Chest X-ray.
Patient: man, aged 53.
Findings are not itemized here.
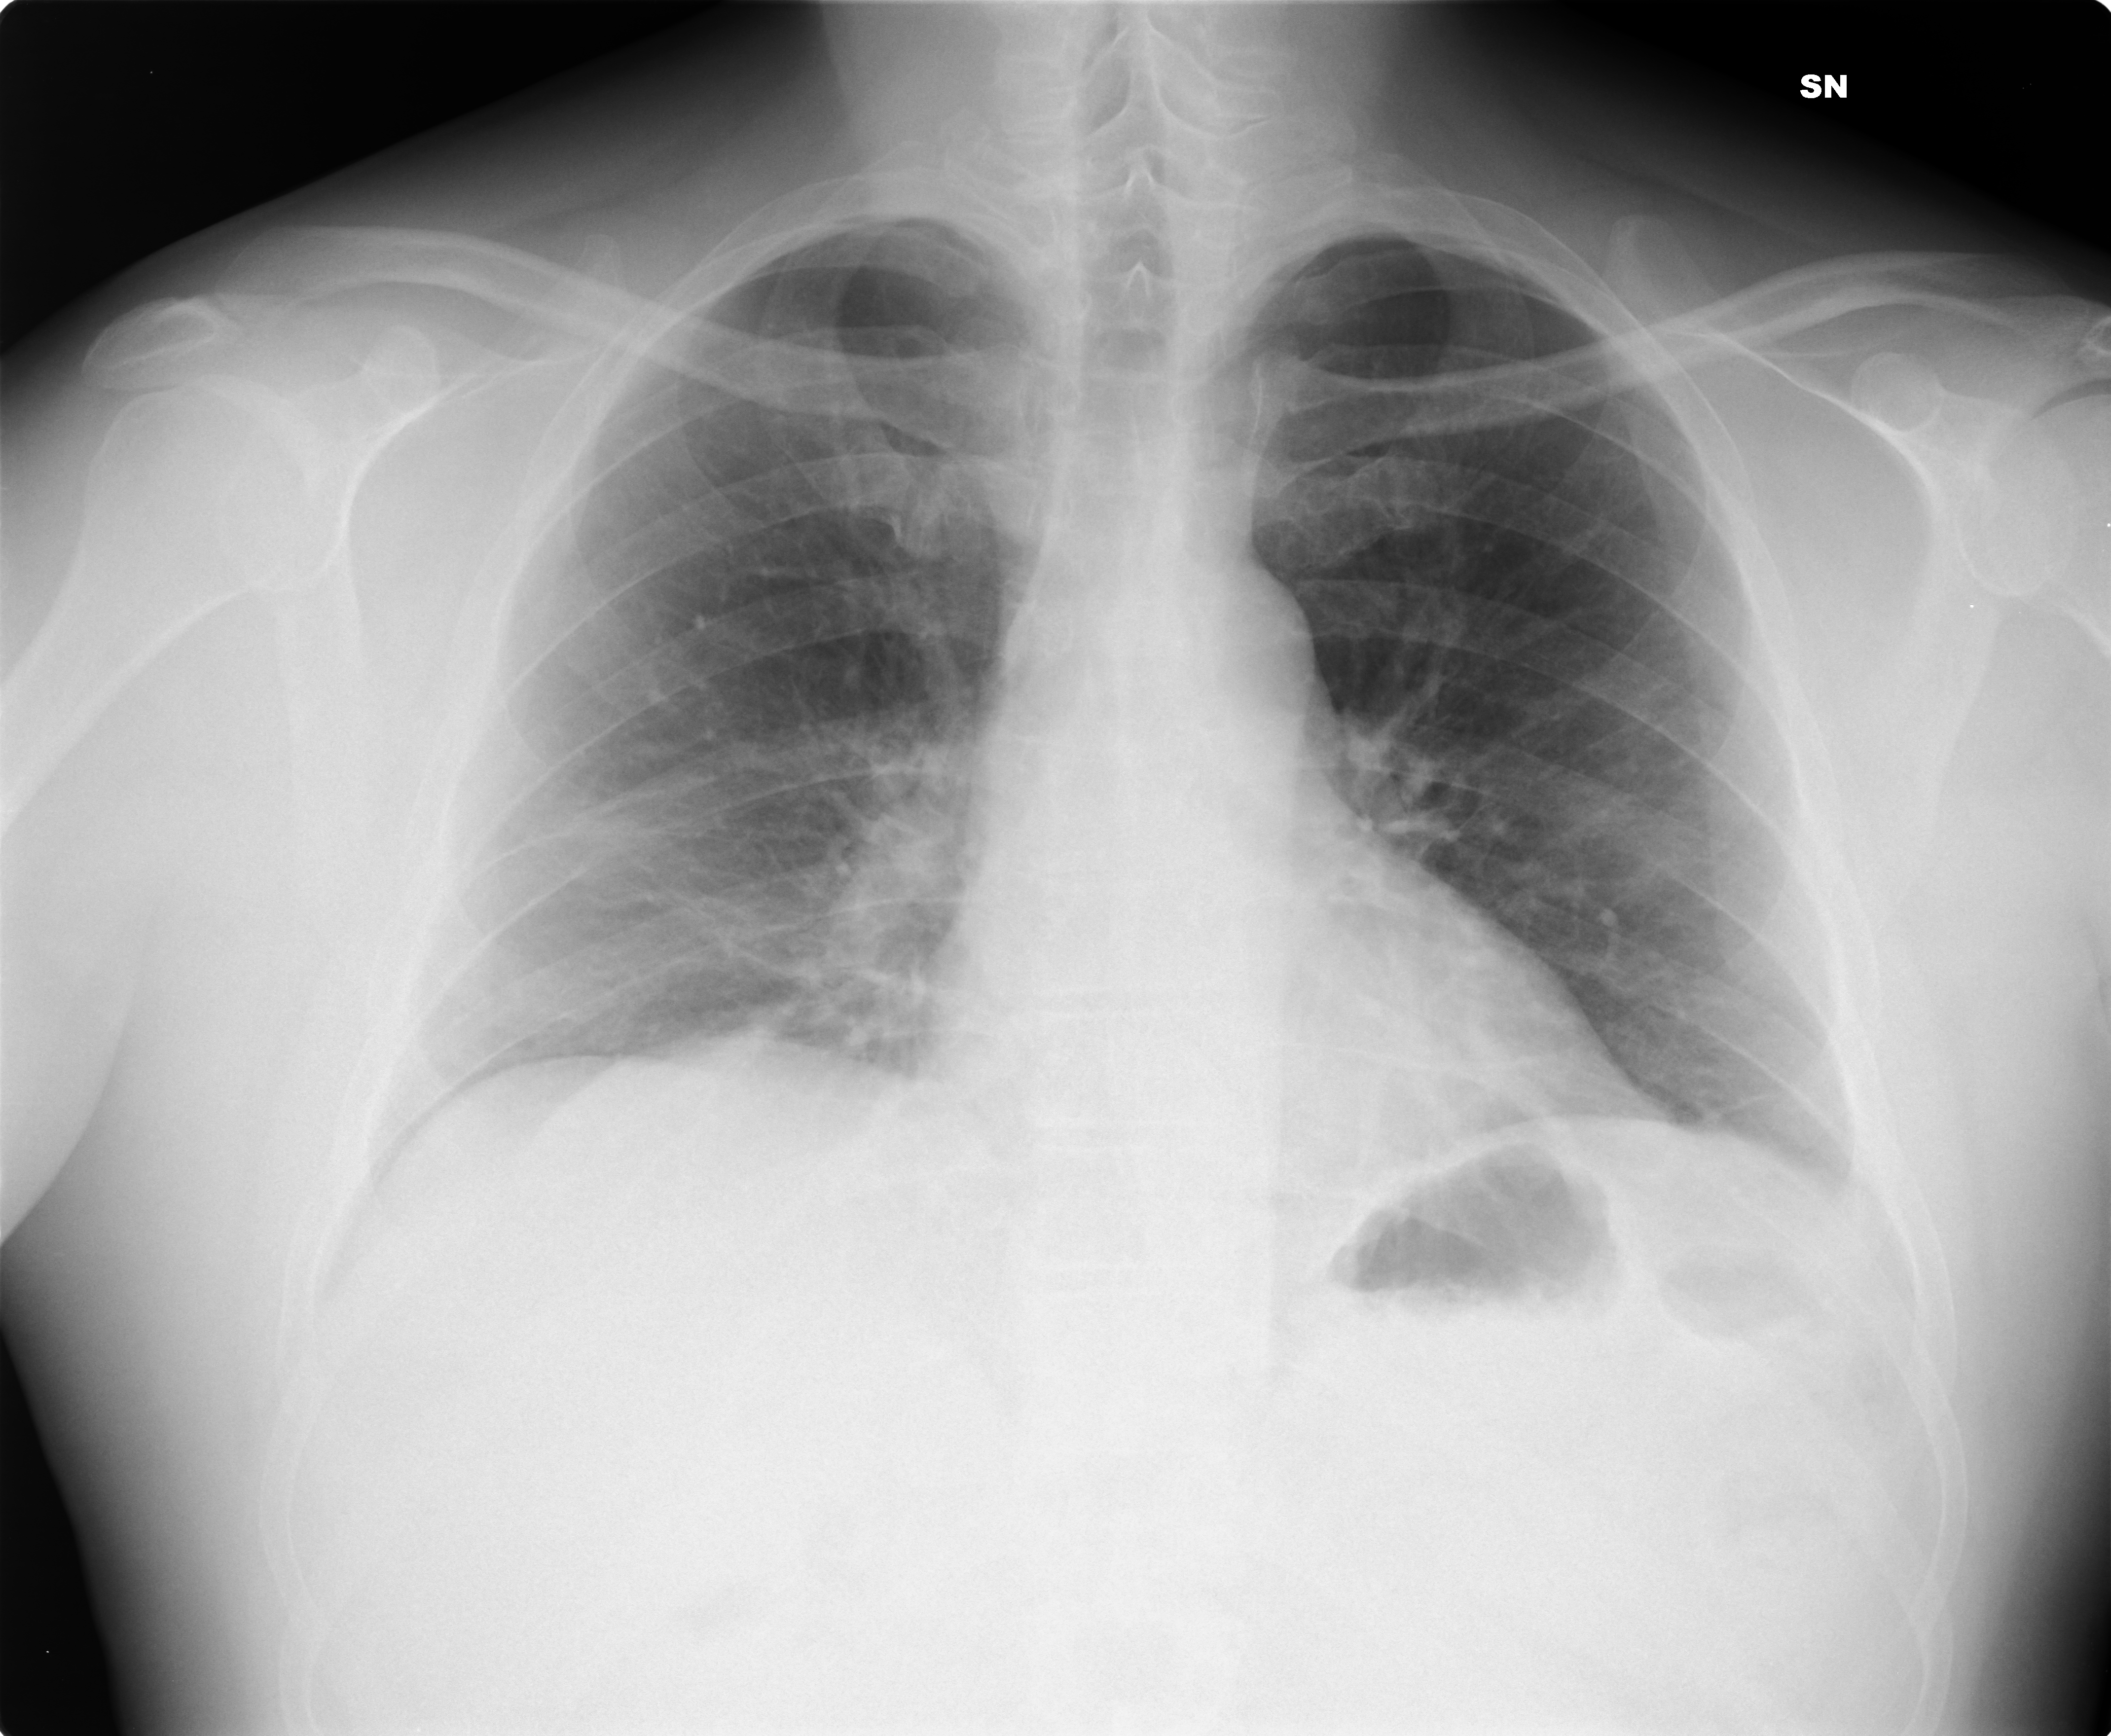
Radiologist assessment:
No apparent lung finding recorded.
SARS-CoV-2 swab:
Positive (virus detected).